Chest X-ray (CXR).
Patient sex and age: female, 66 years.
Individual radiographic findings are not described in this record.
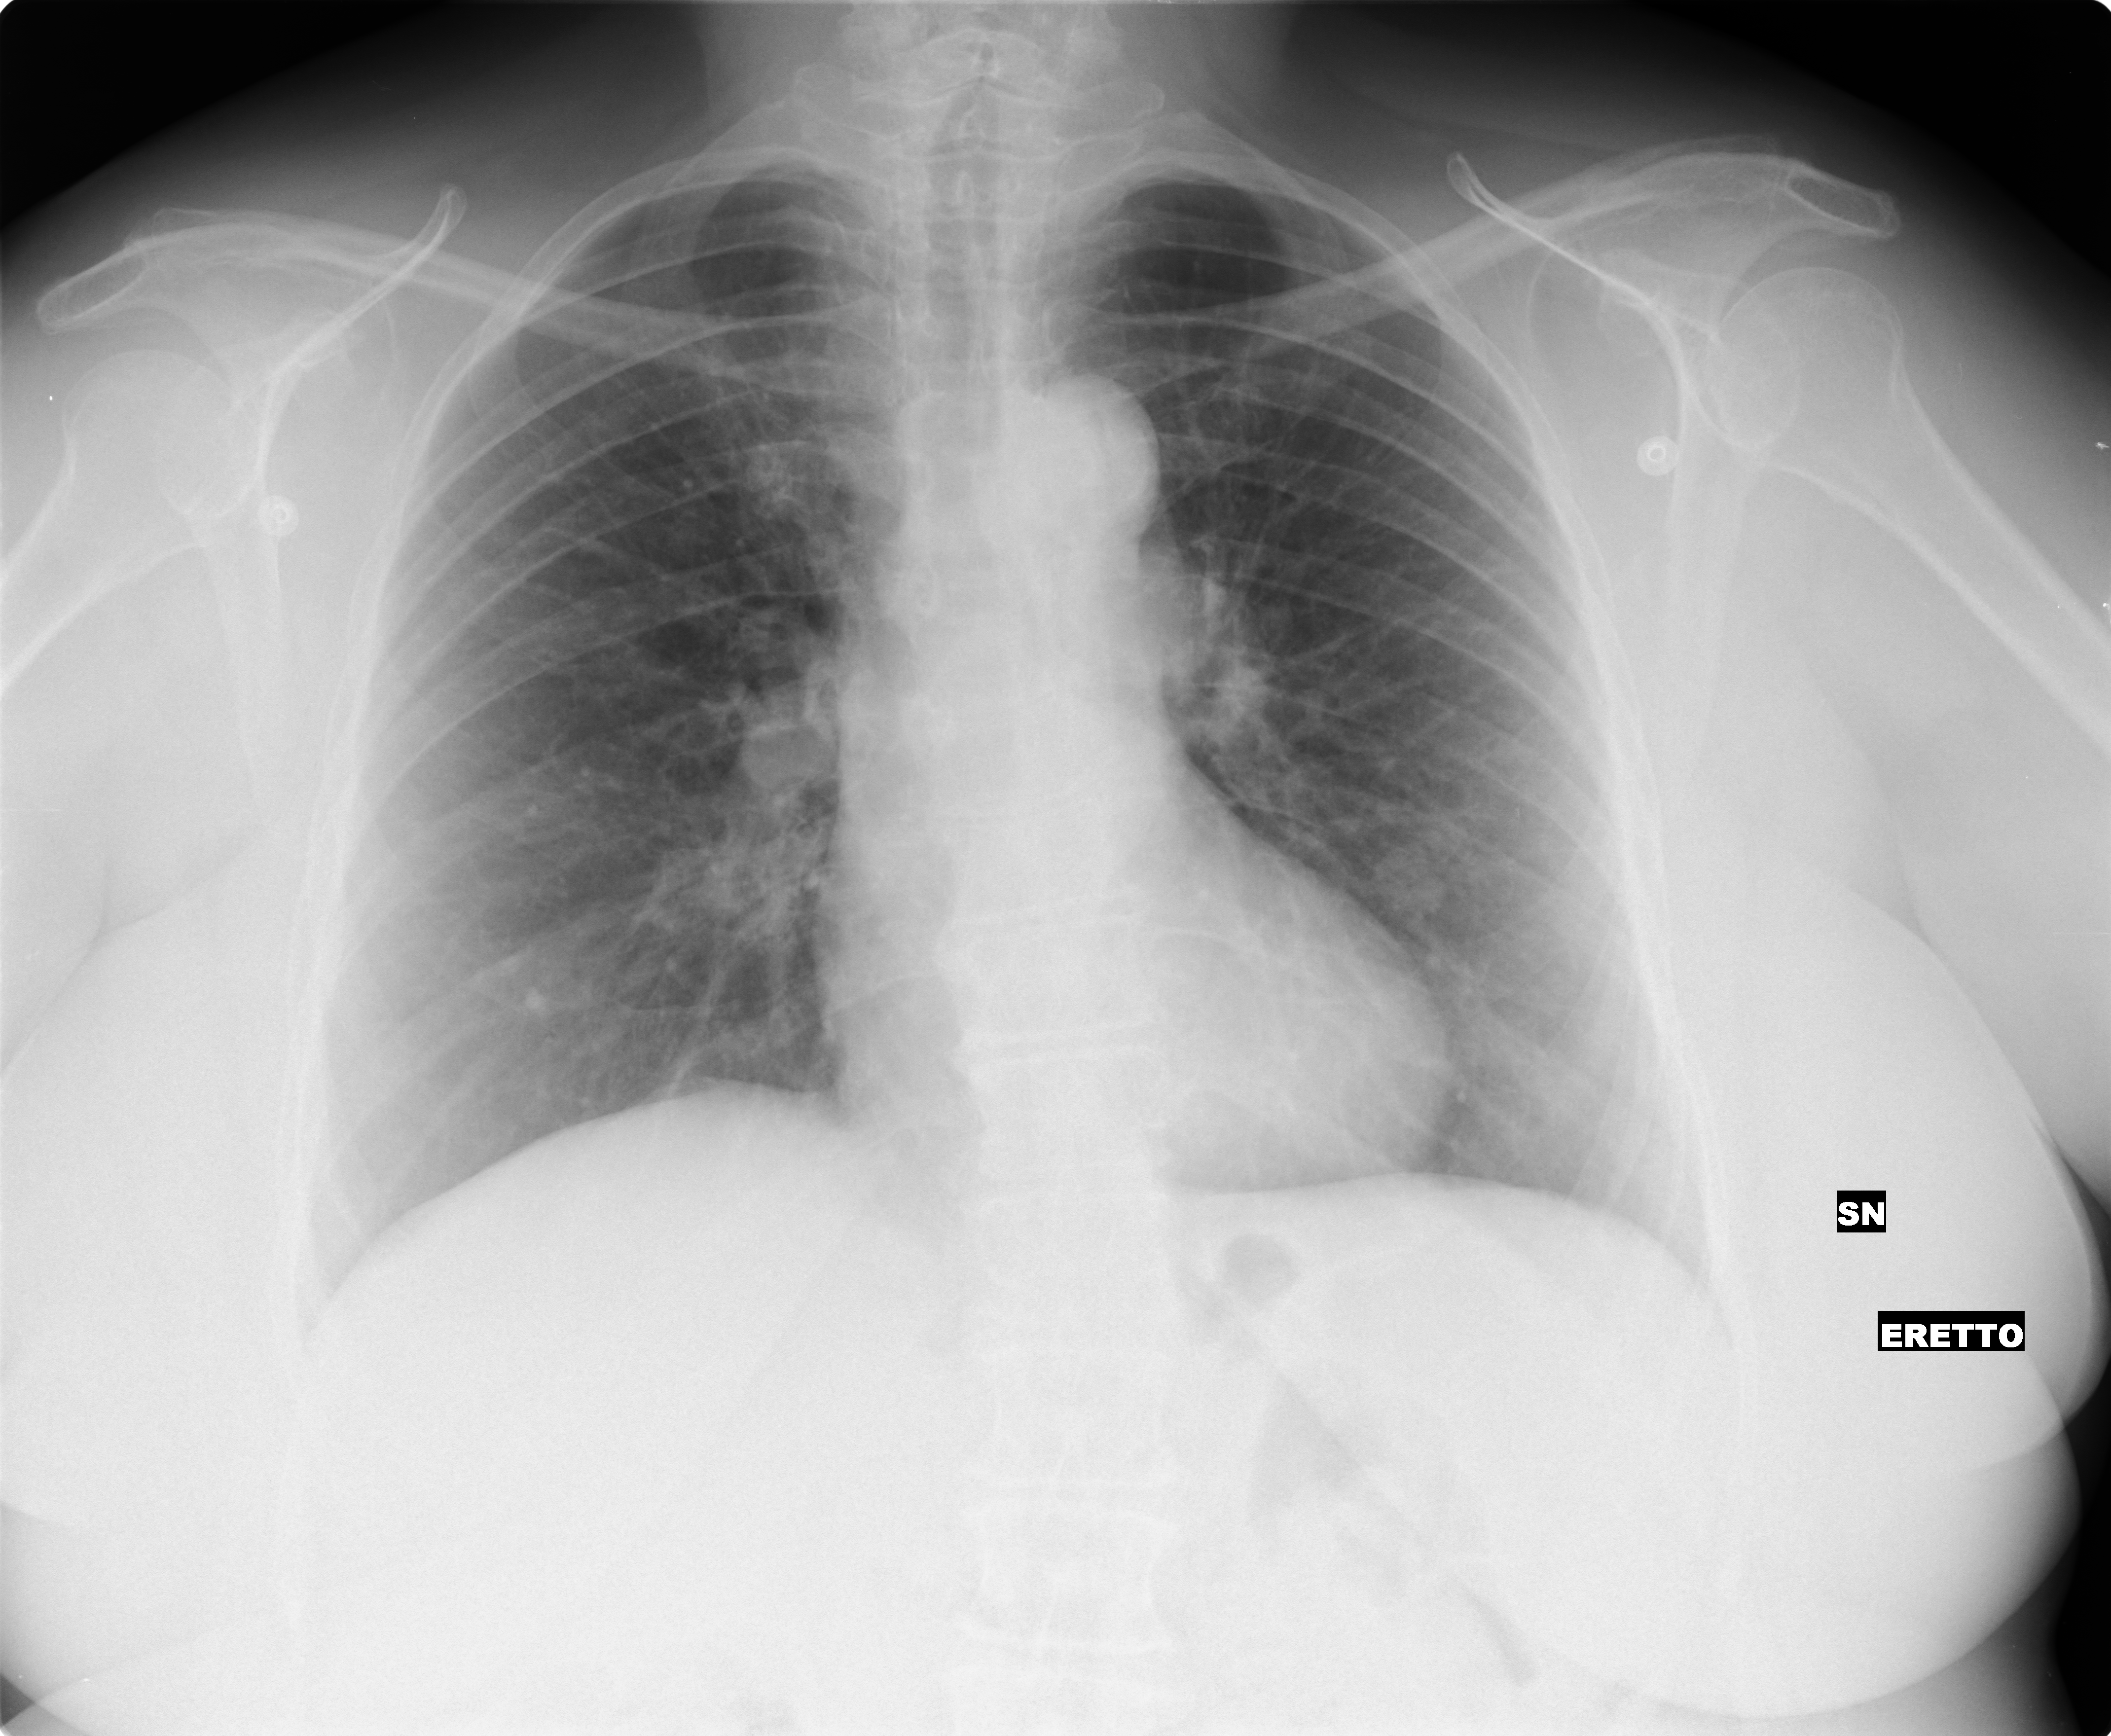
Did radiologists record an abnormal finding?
Yes. A radiological abnormality was recorded on review by radiologists.
The patient's COVID-19 swab test came back positive.